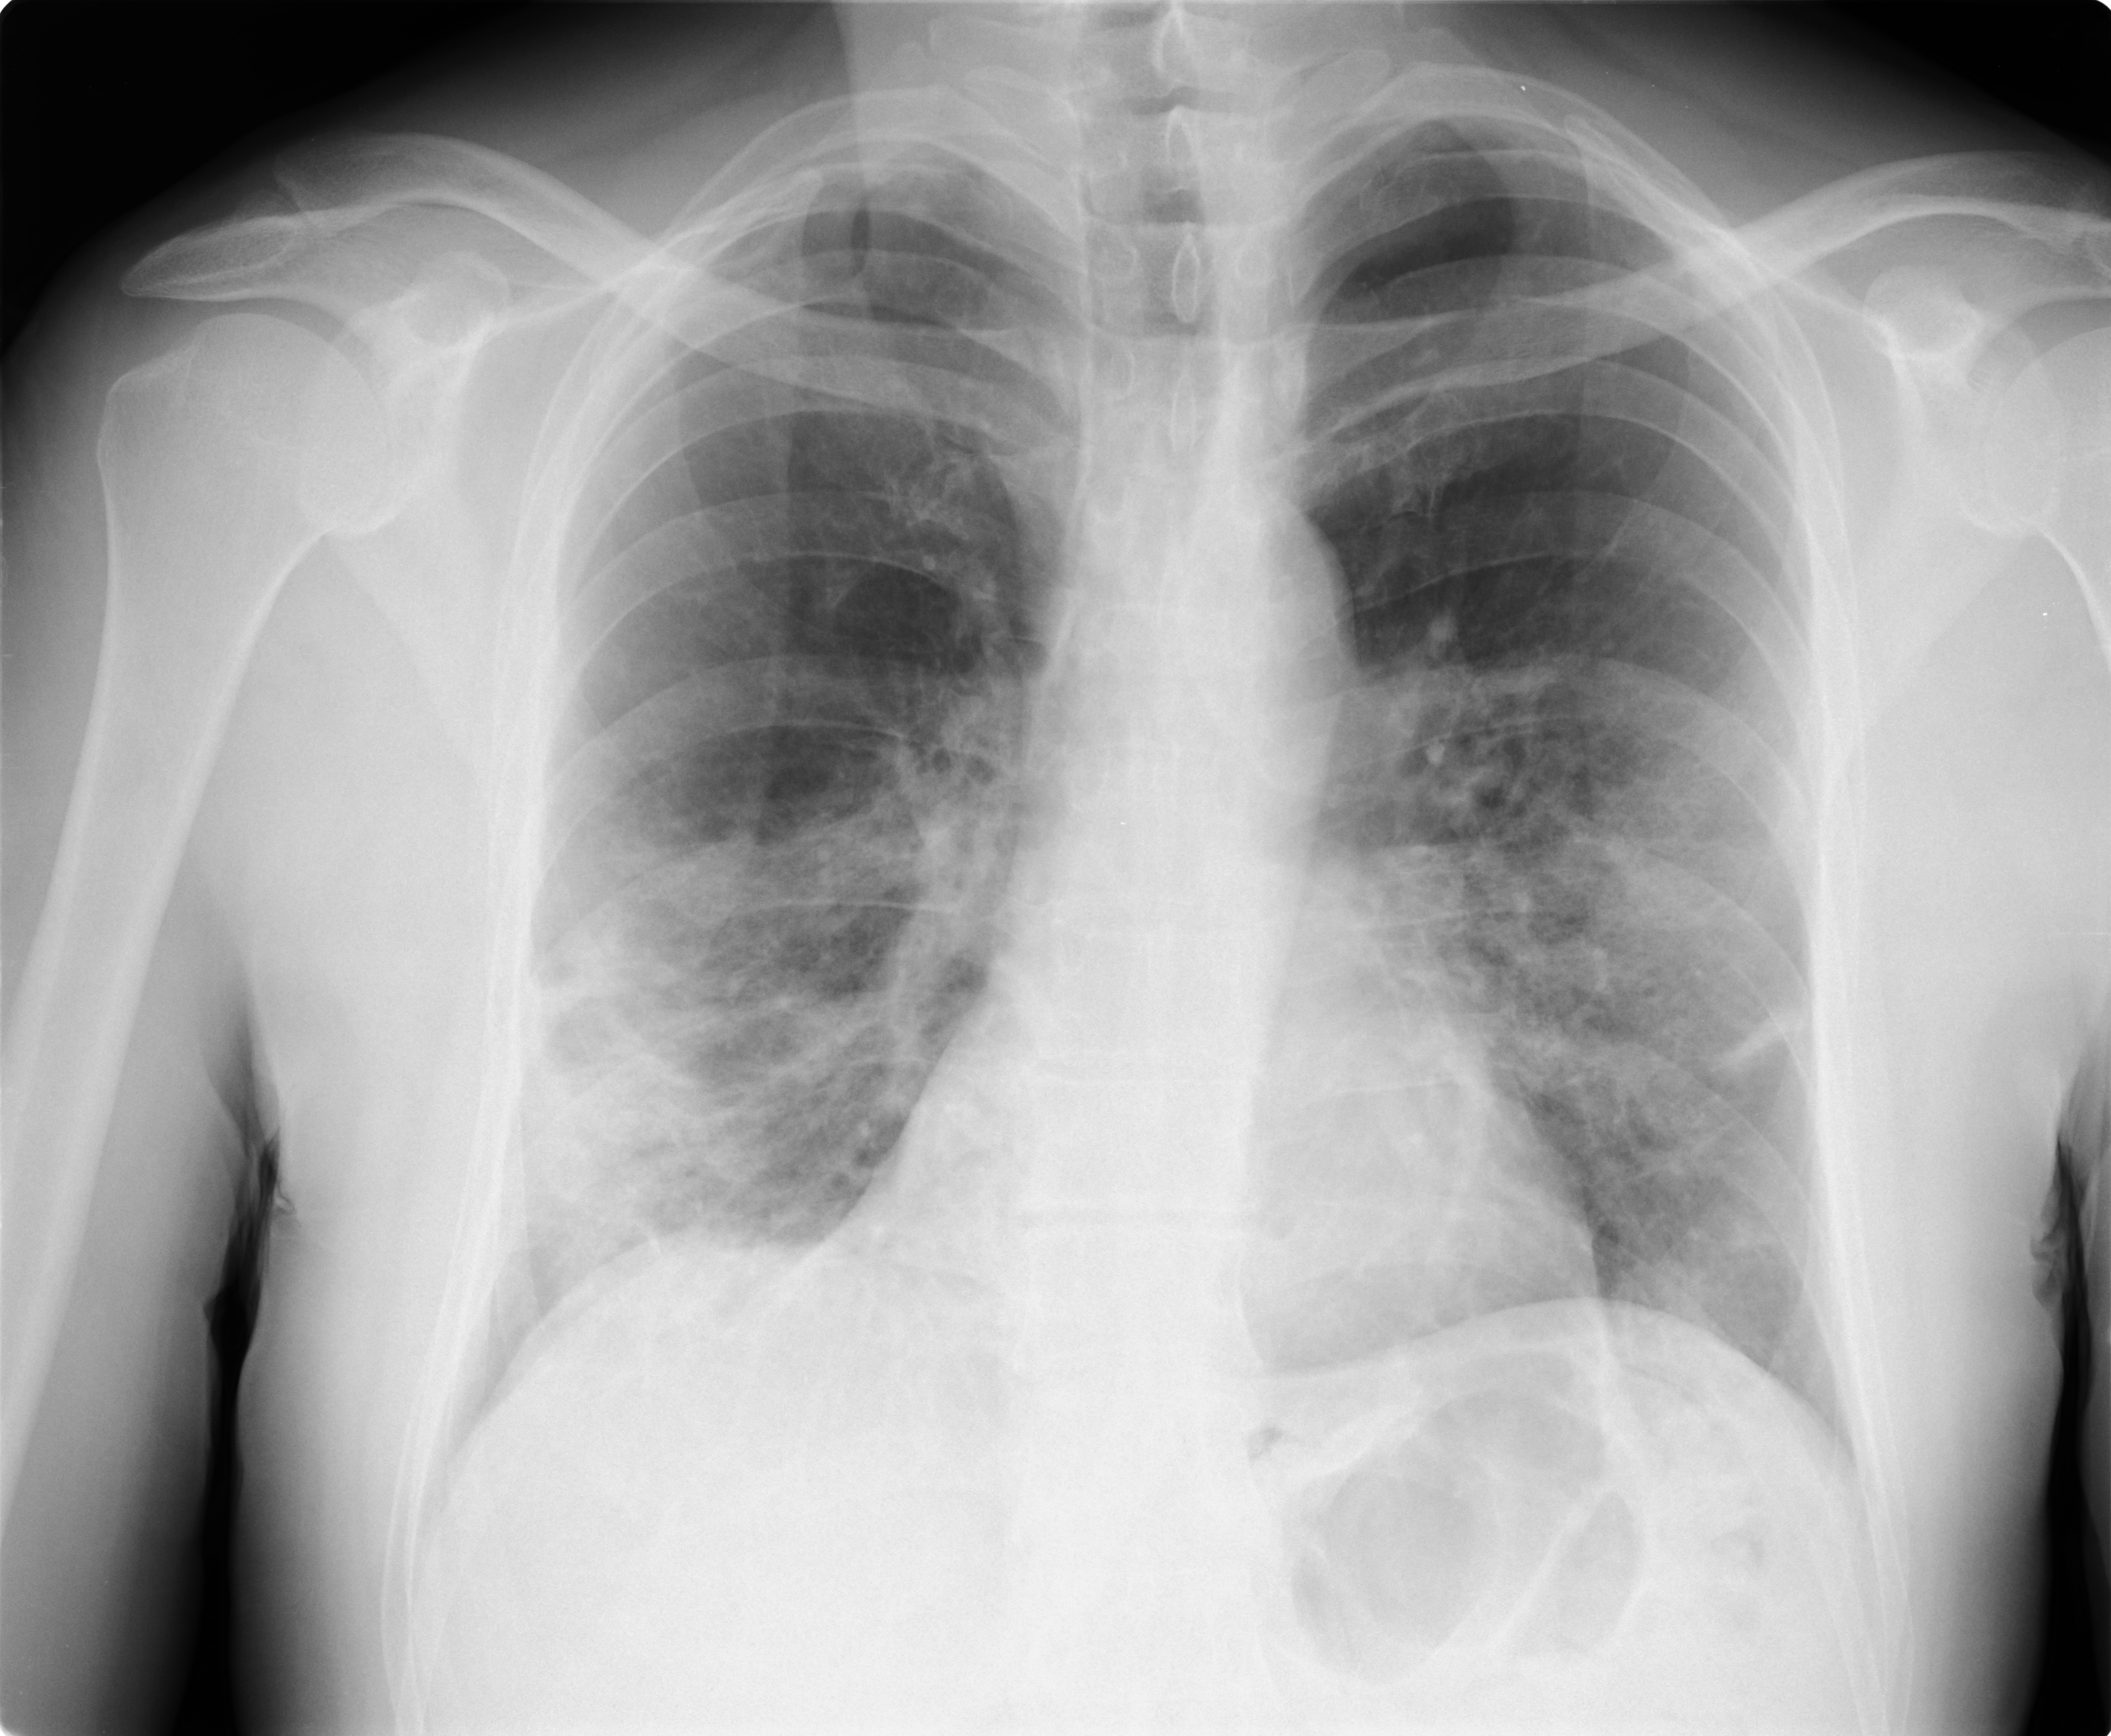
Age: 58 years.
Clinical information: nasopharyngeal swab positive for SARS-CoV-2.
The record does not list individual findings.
Study: chest radiograph
Patient sex: male
Radiologists' label: abnormal (finding recorded)